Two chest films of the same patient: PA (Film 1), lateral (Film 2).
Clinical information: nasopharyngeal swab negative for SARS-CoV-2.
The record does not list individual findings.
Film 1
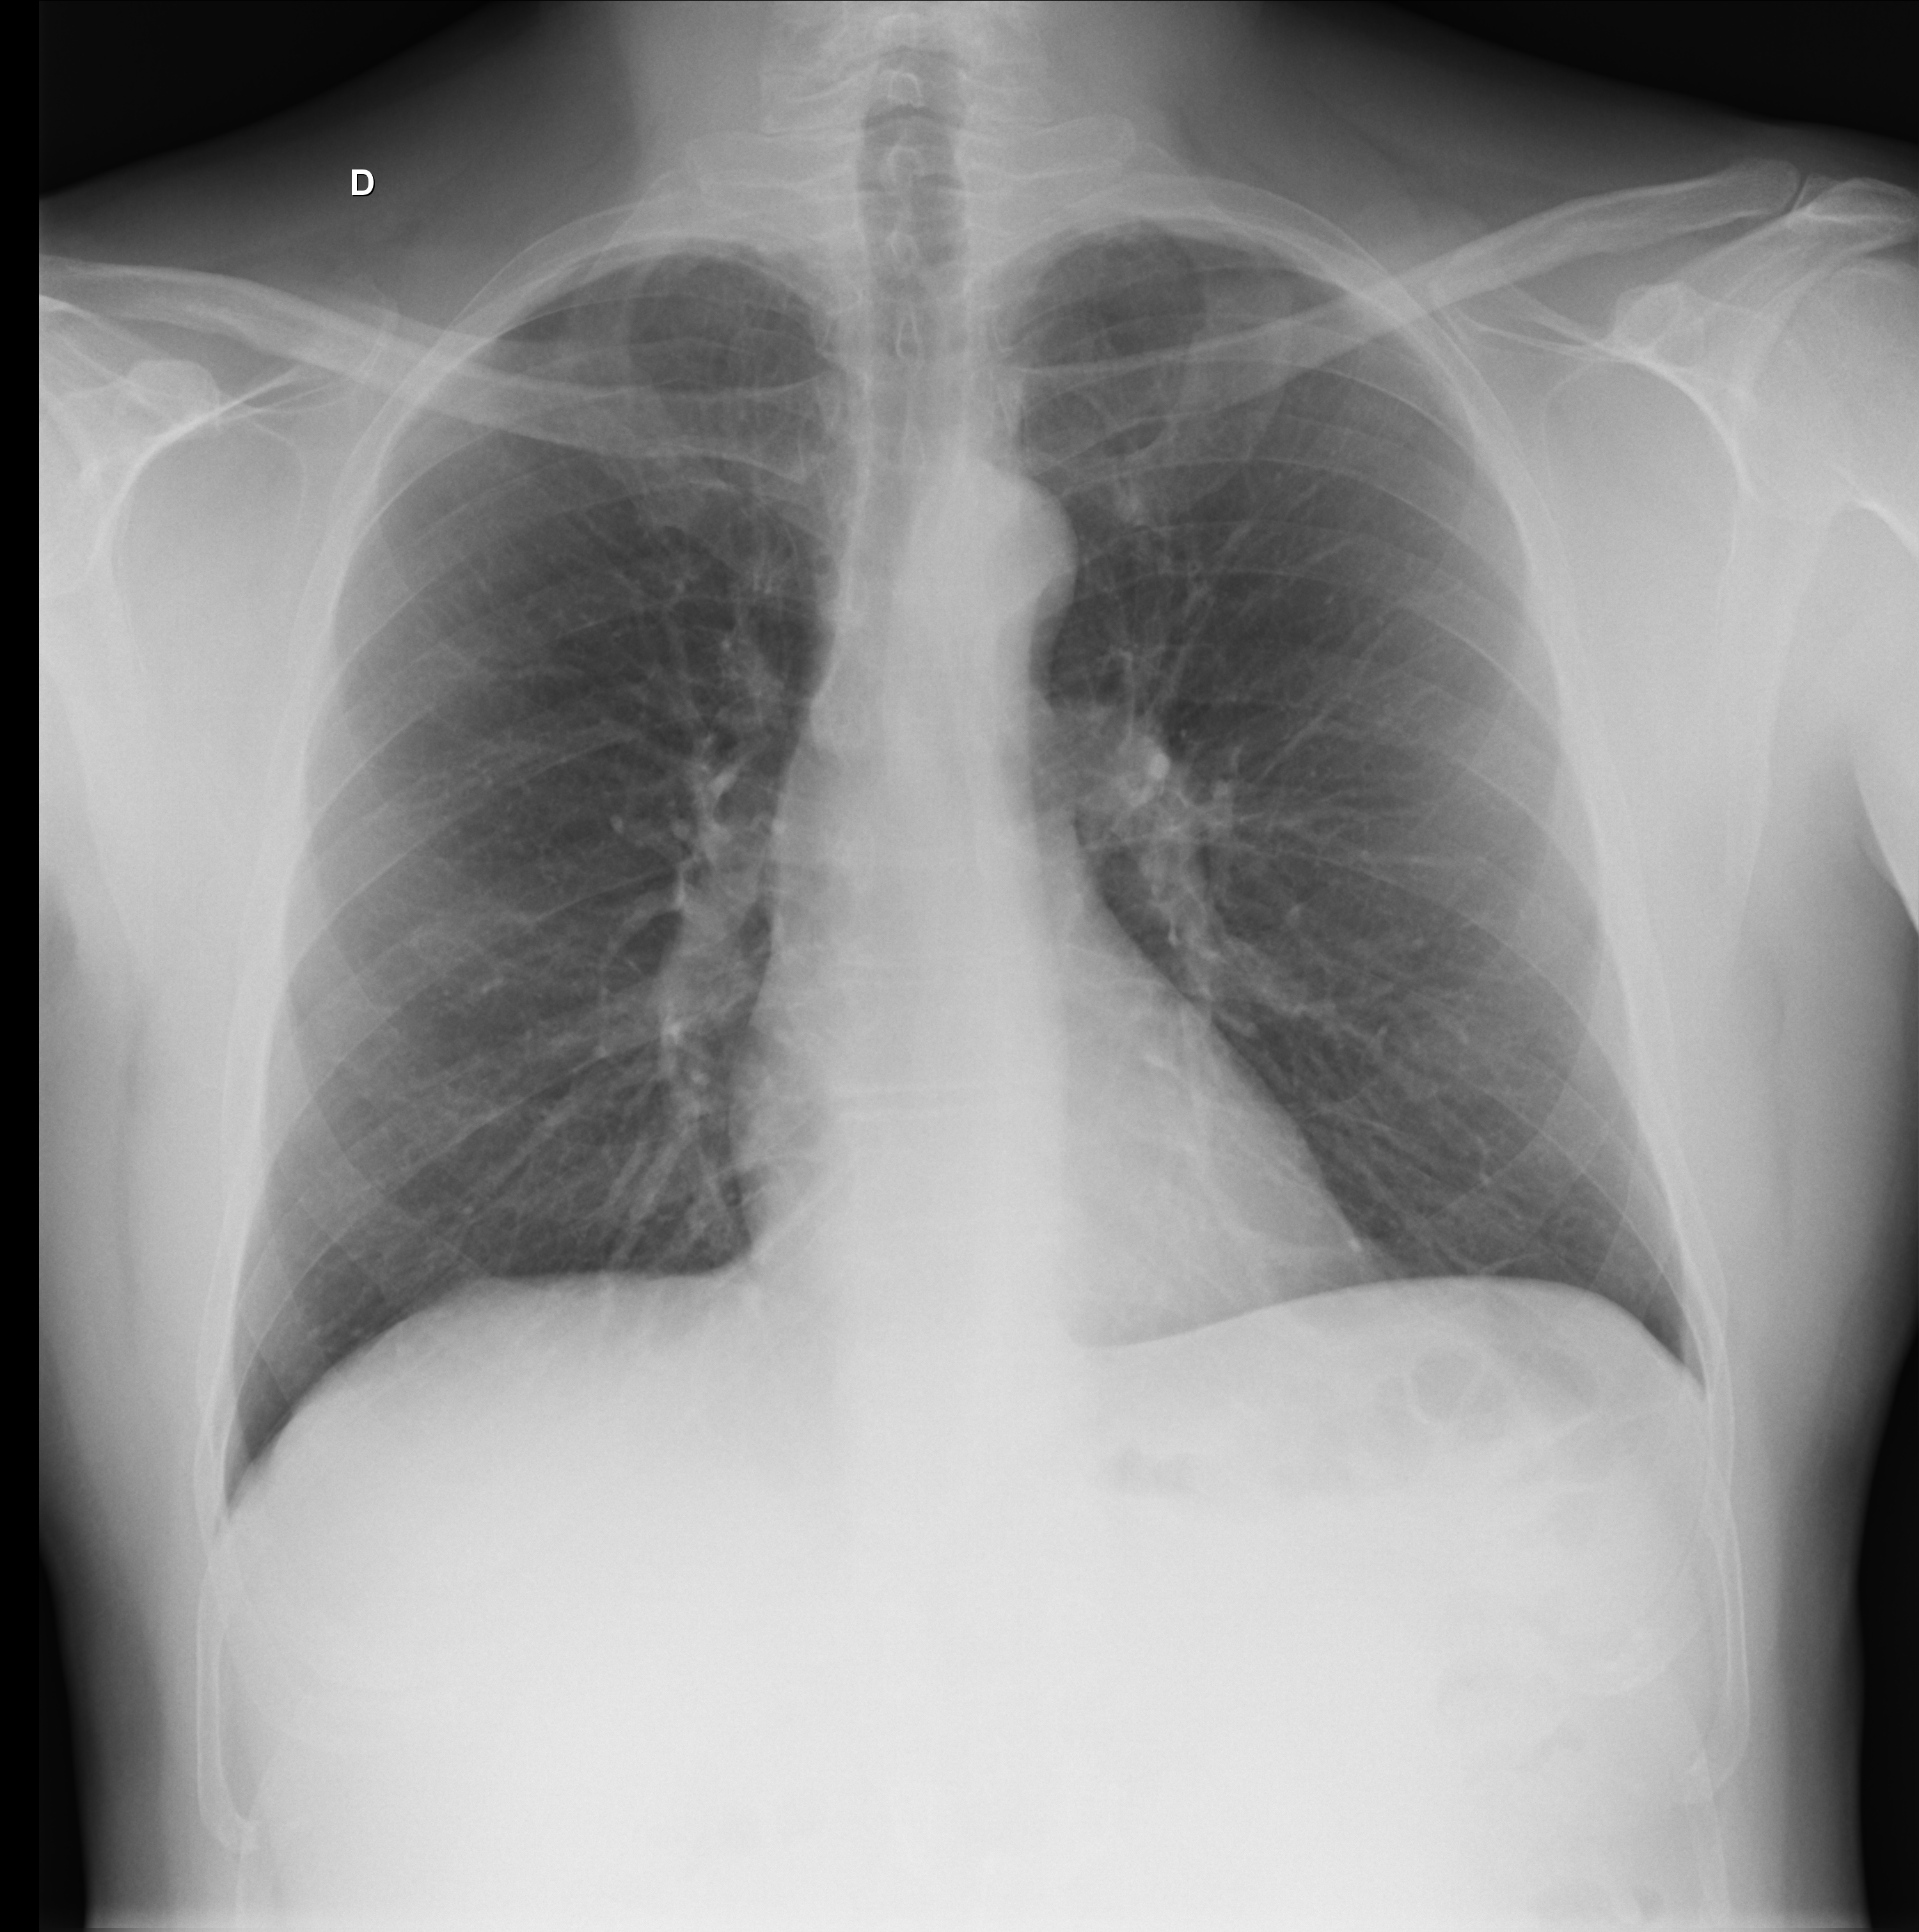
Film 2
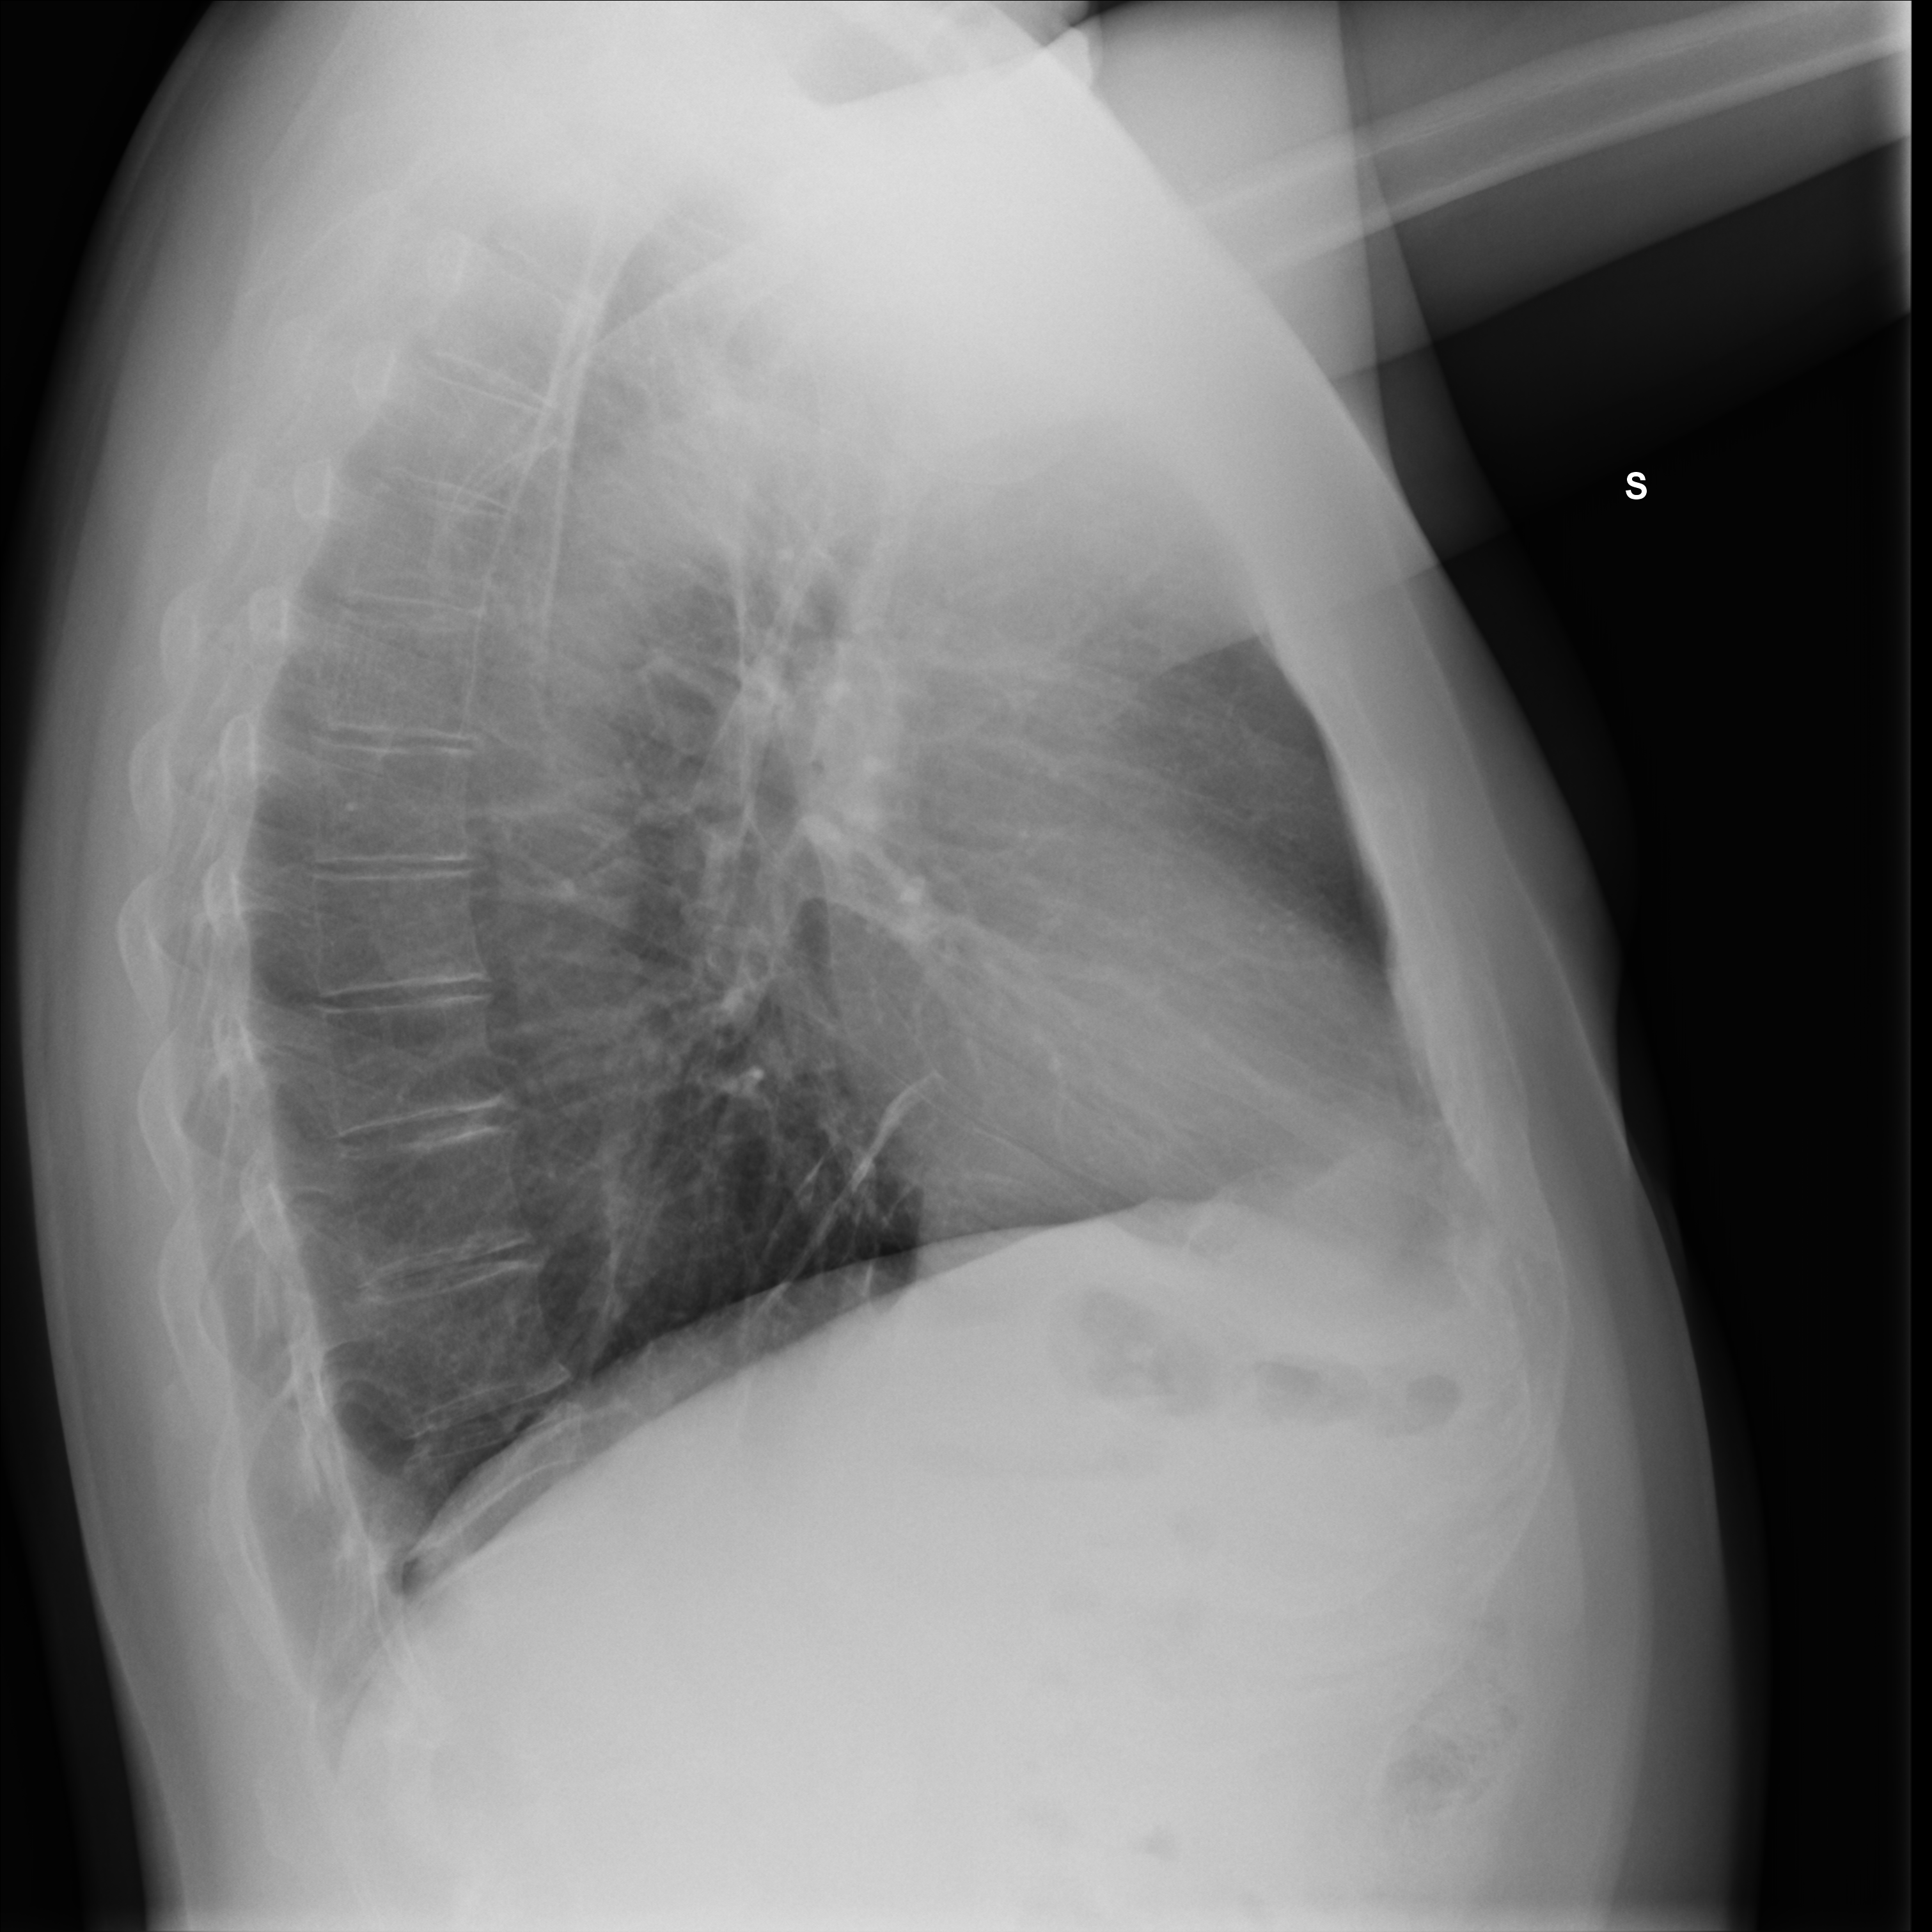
According to the record, there is no apparent lung pathology.